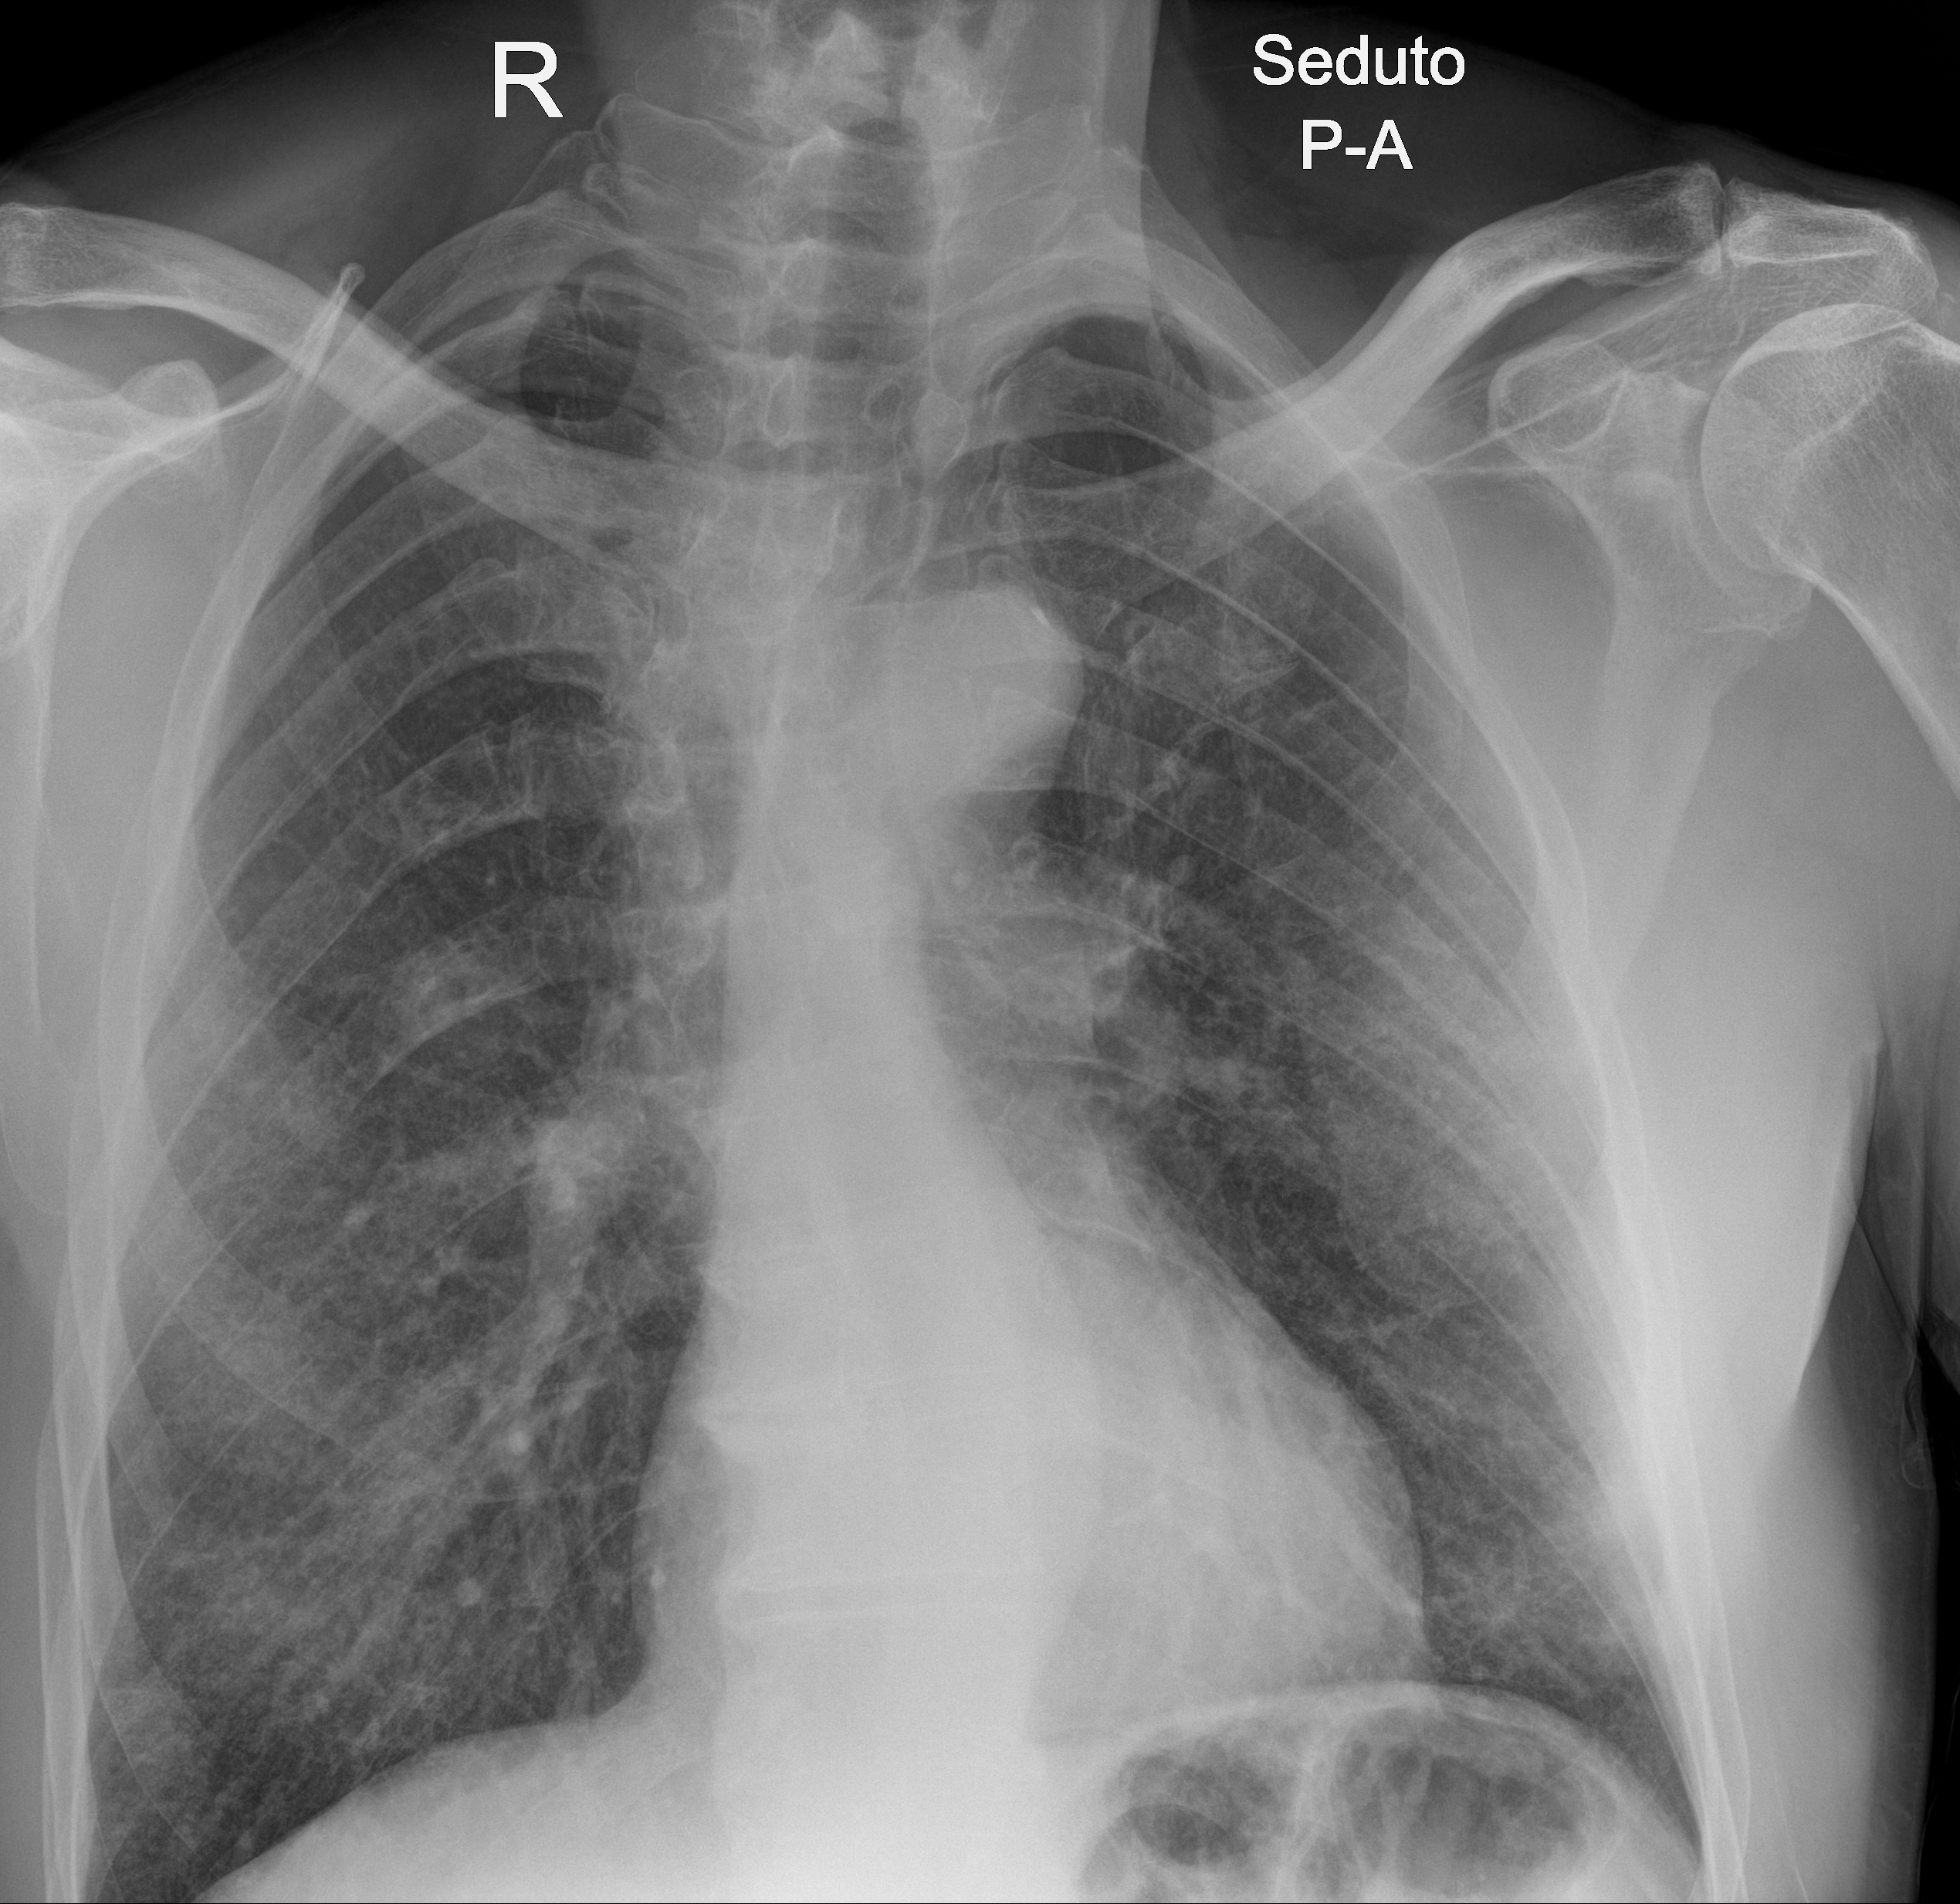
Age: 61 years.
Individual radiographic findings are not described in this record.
Study: chest X-ray
View: PA
Patient sex: male
SARS-CoV-2 swab result: positive